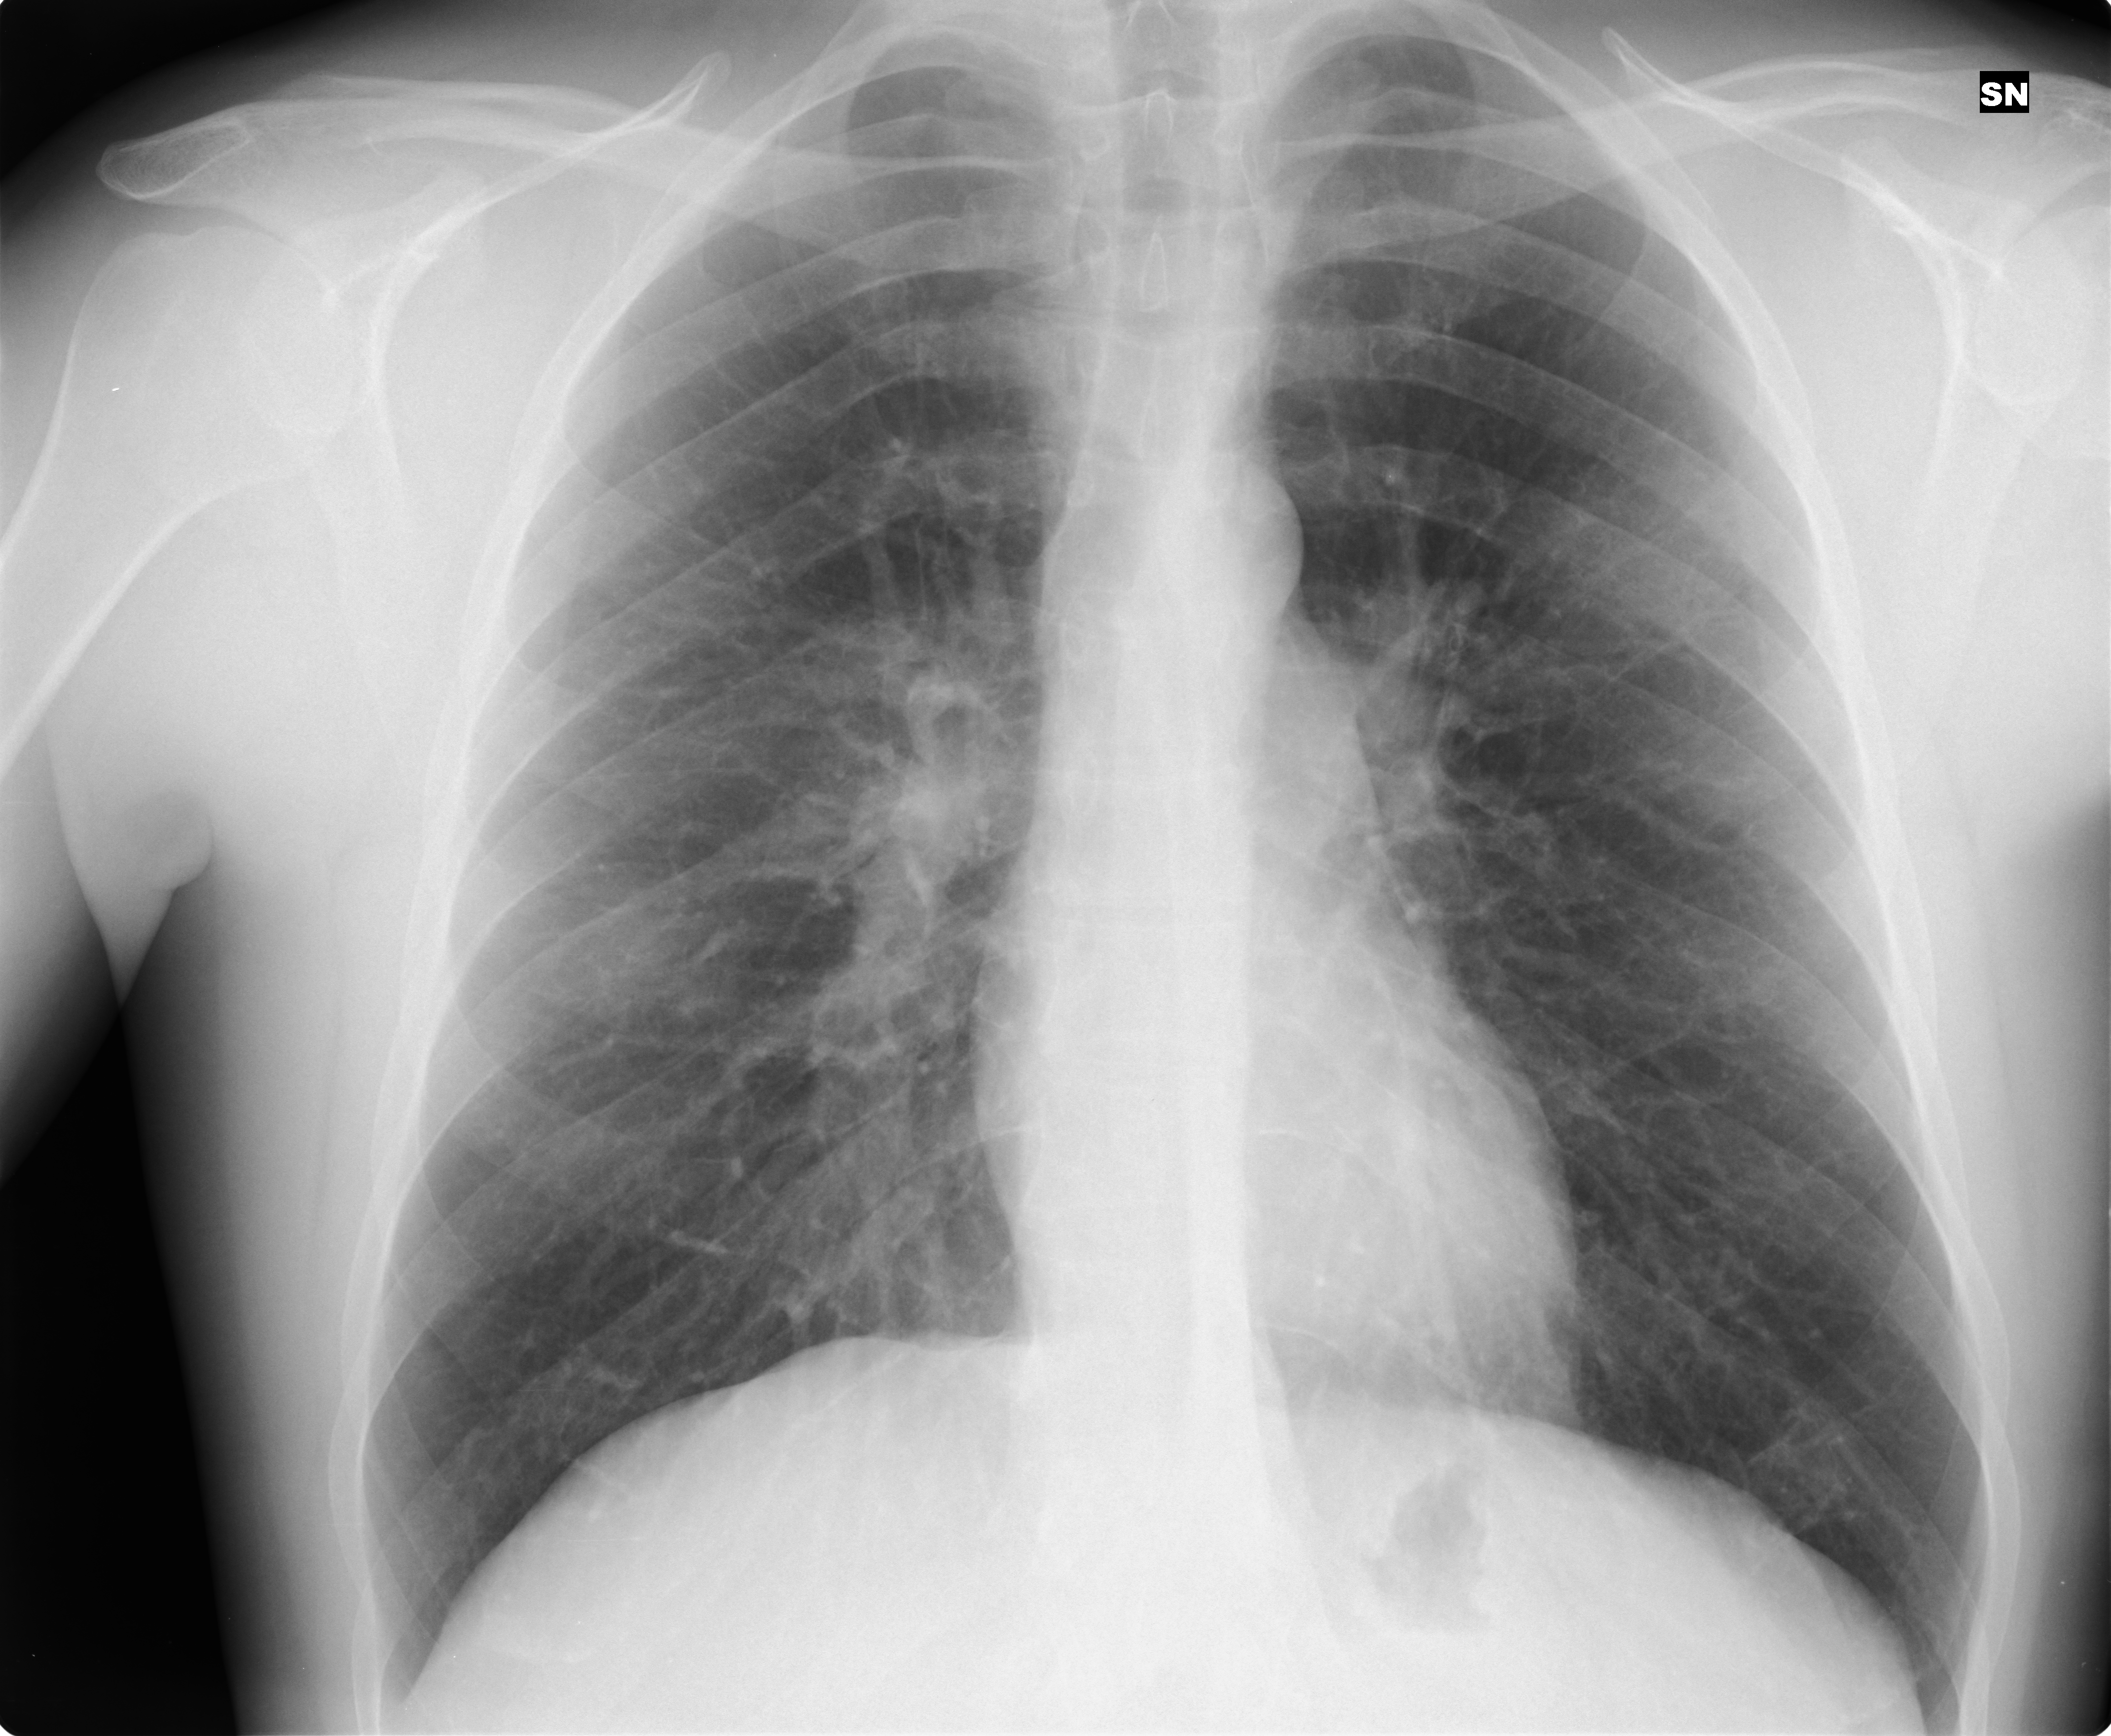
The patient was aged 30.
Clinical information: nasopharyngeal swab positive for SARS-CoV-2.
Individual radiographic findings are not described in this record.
Chest X-ray (CXR).
A radiological abnormality was recorded on review by radiologists.